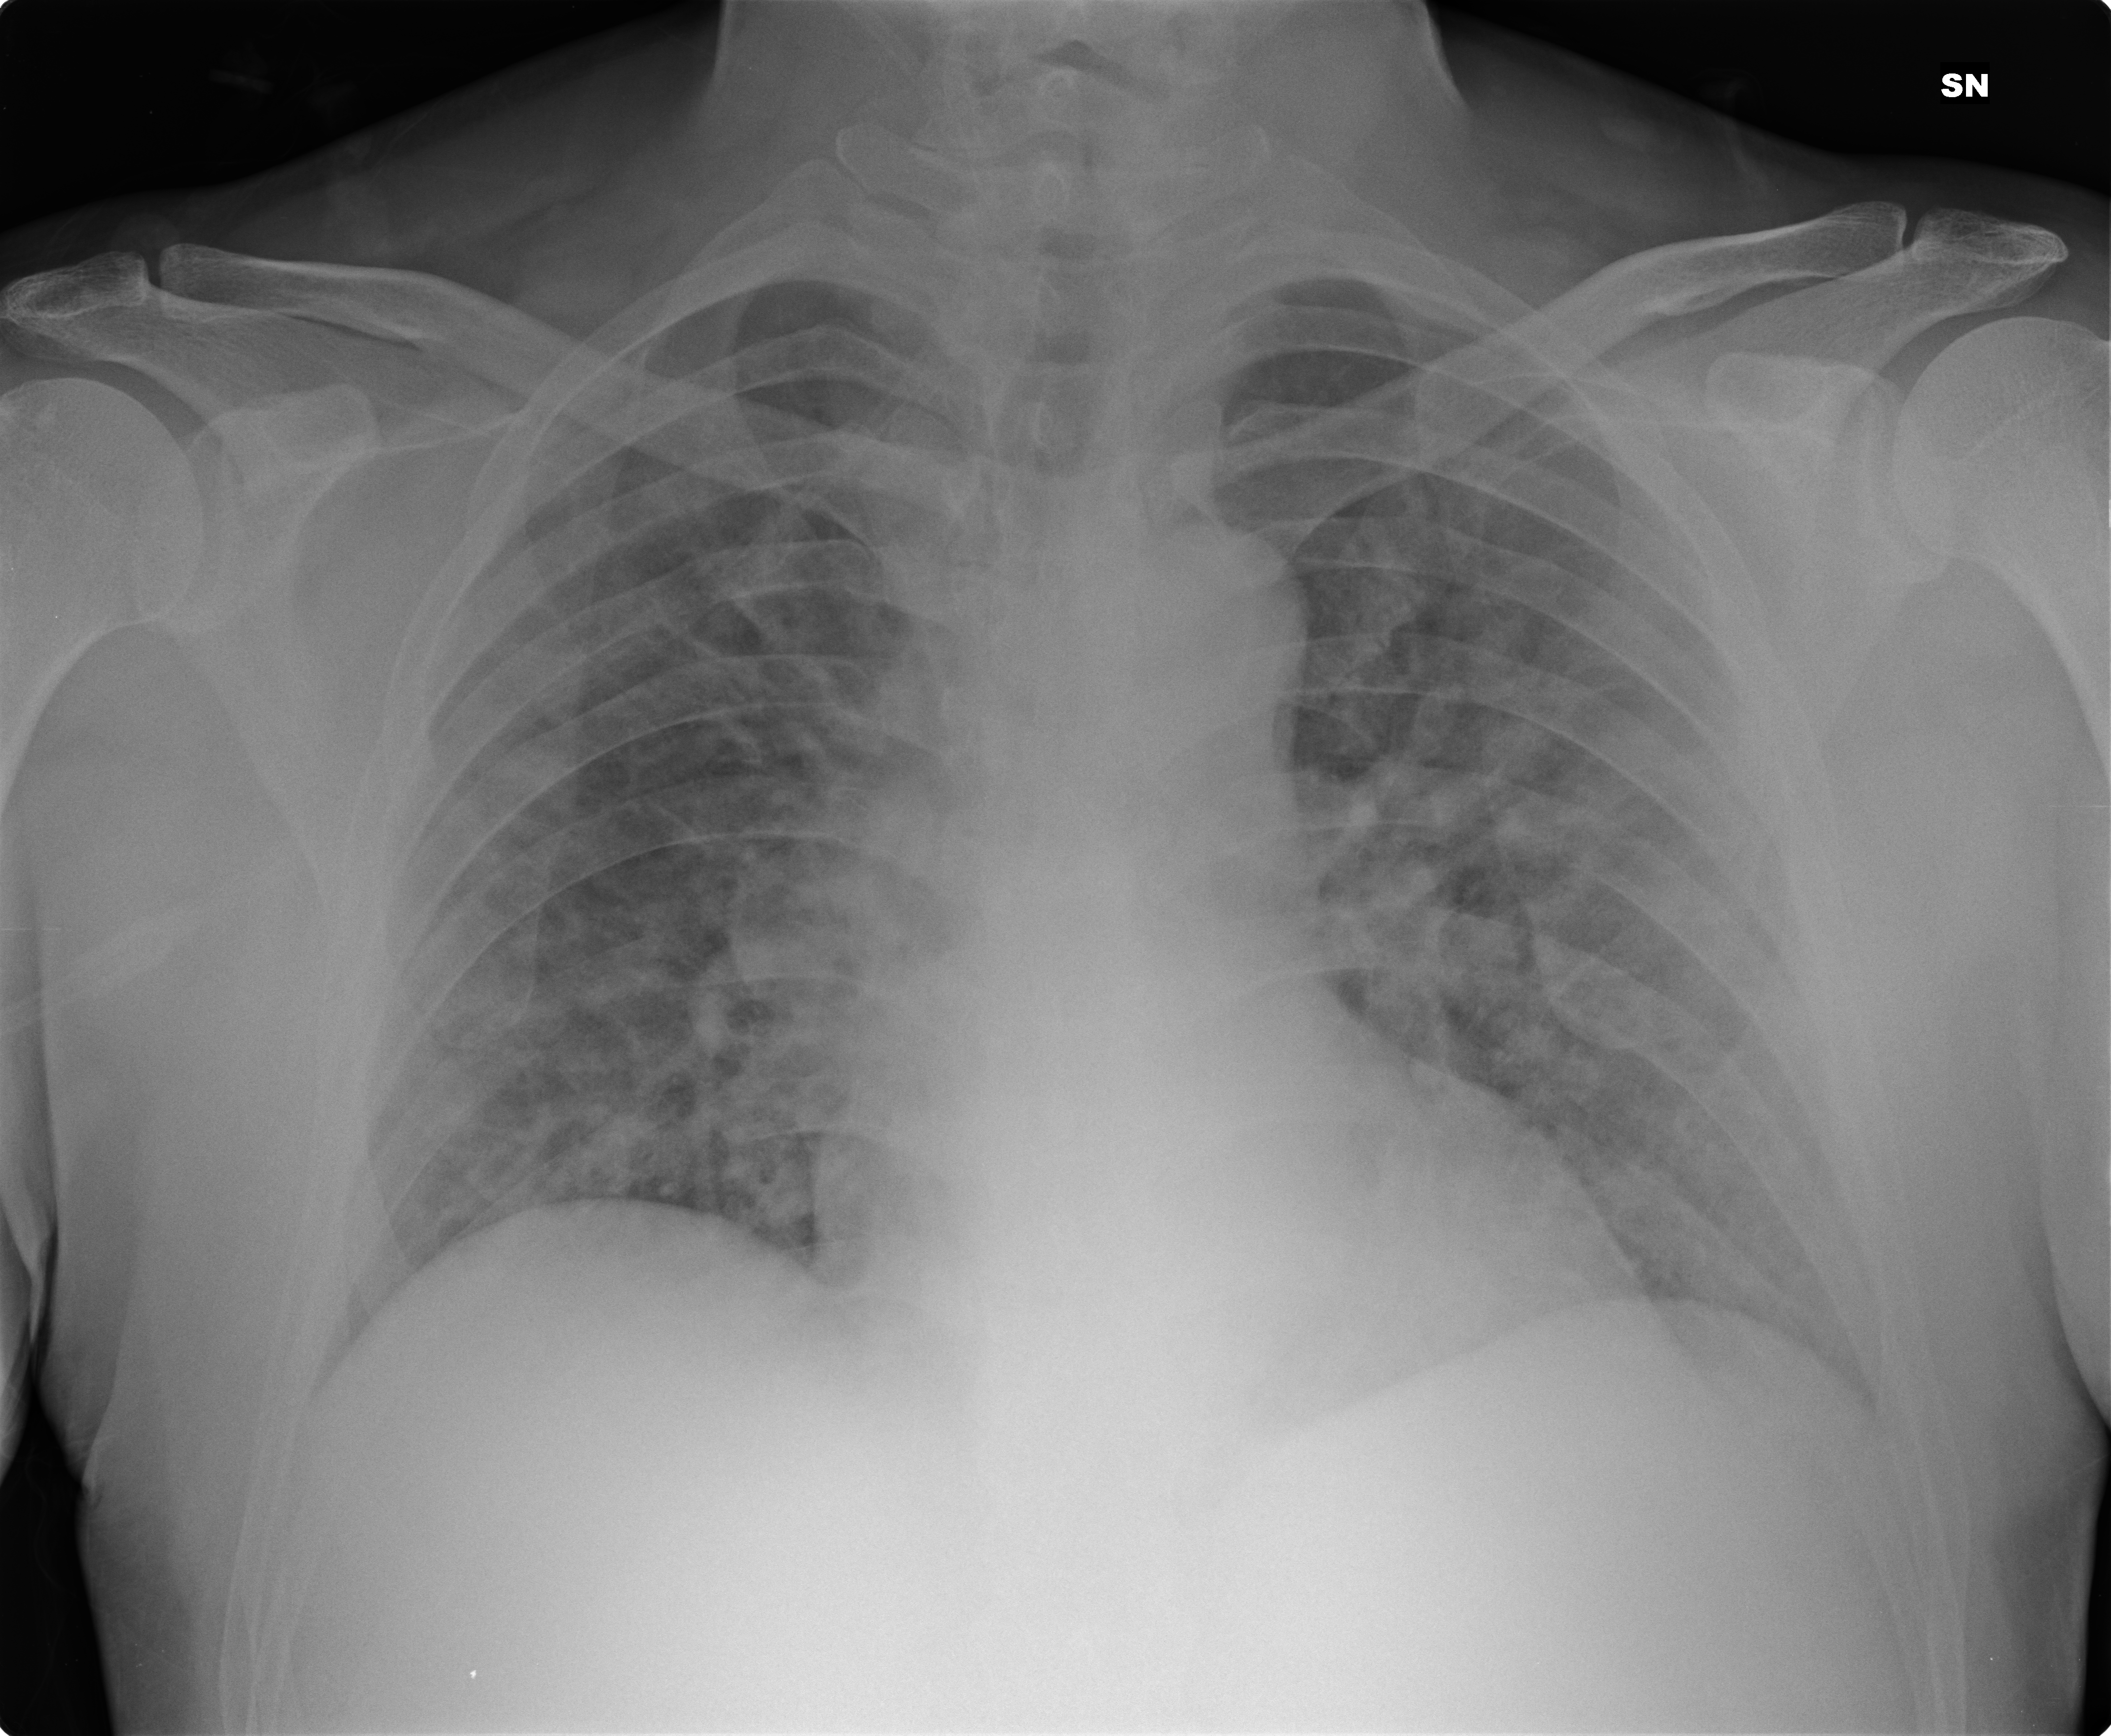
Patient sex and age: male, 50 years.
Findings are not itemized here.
Examination: chest radiograph.
A nasopharyngeal swab confirmed SARS-CoV-2 infection in this patient.
Radiologists classed the examination as showing a radiological finding.